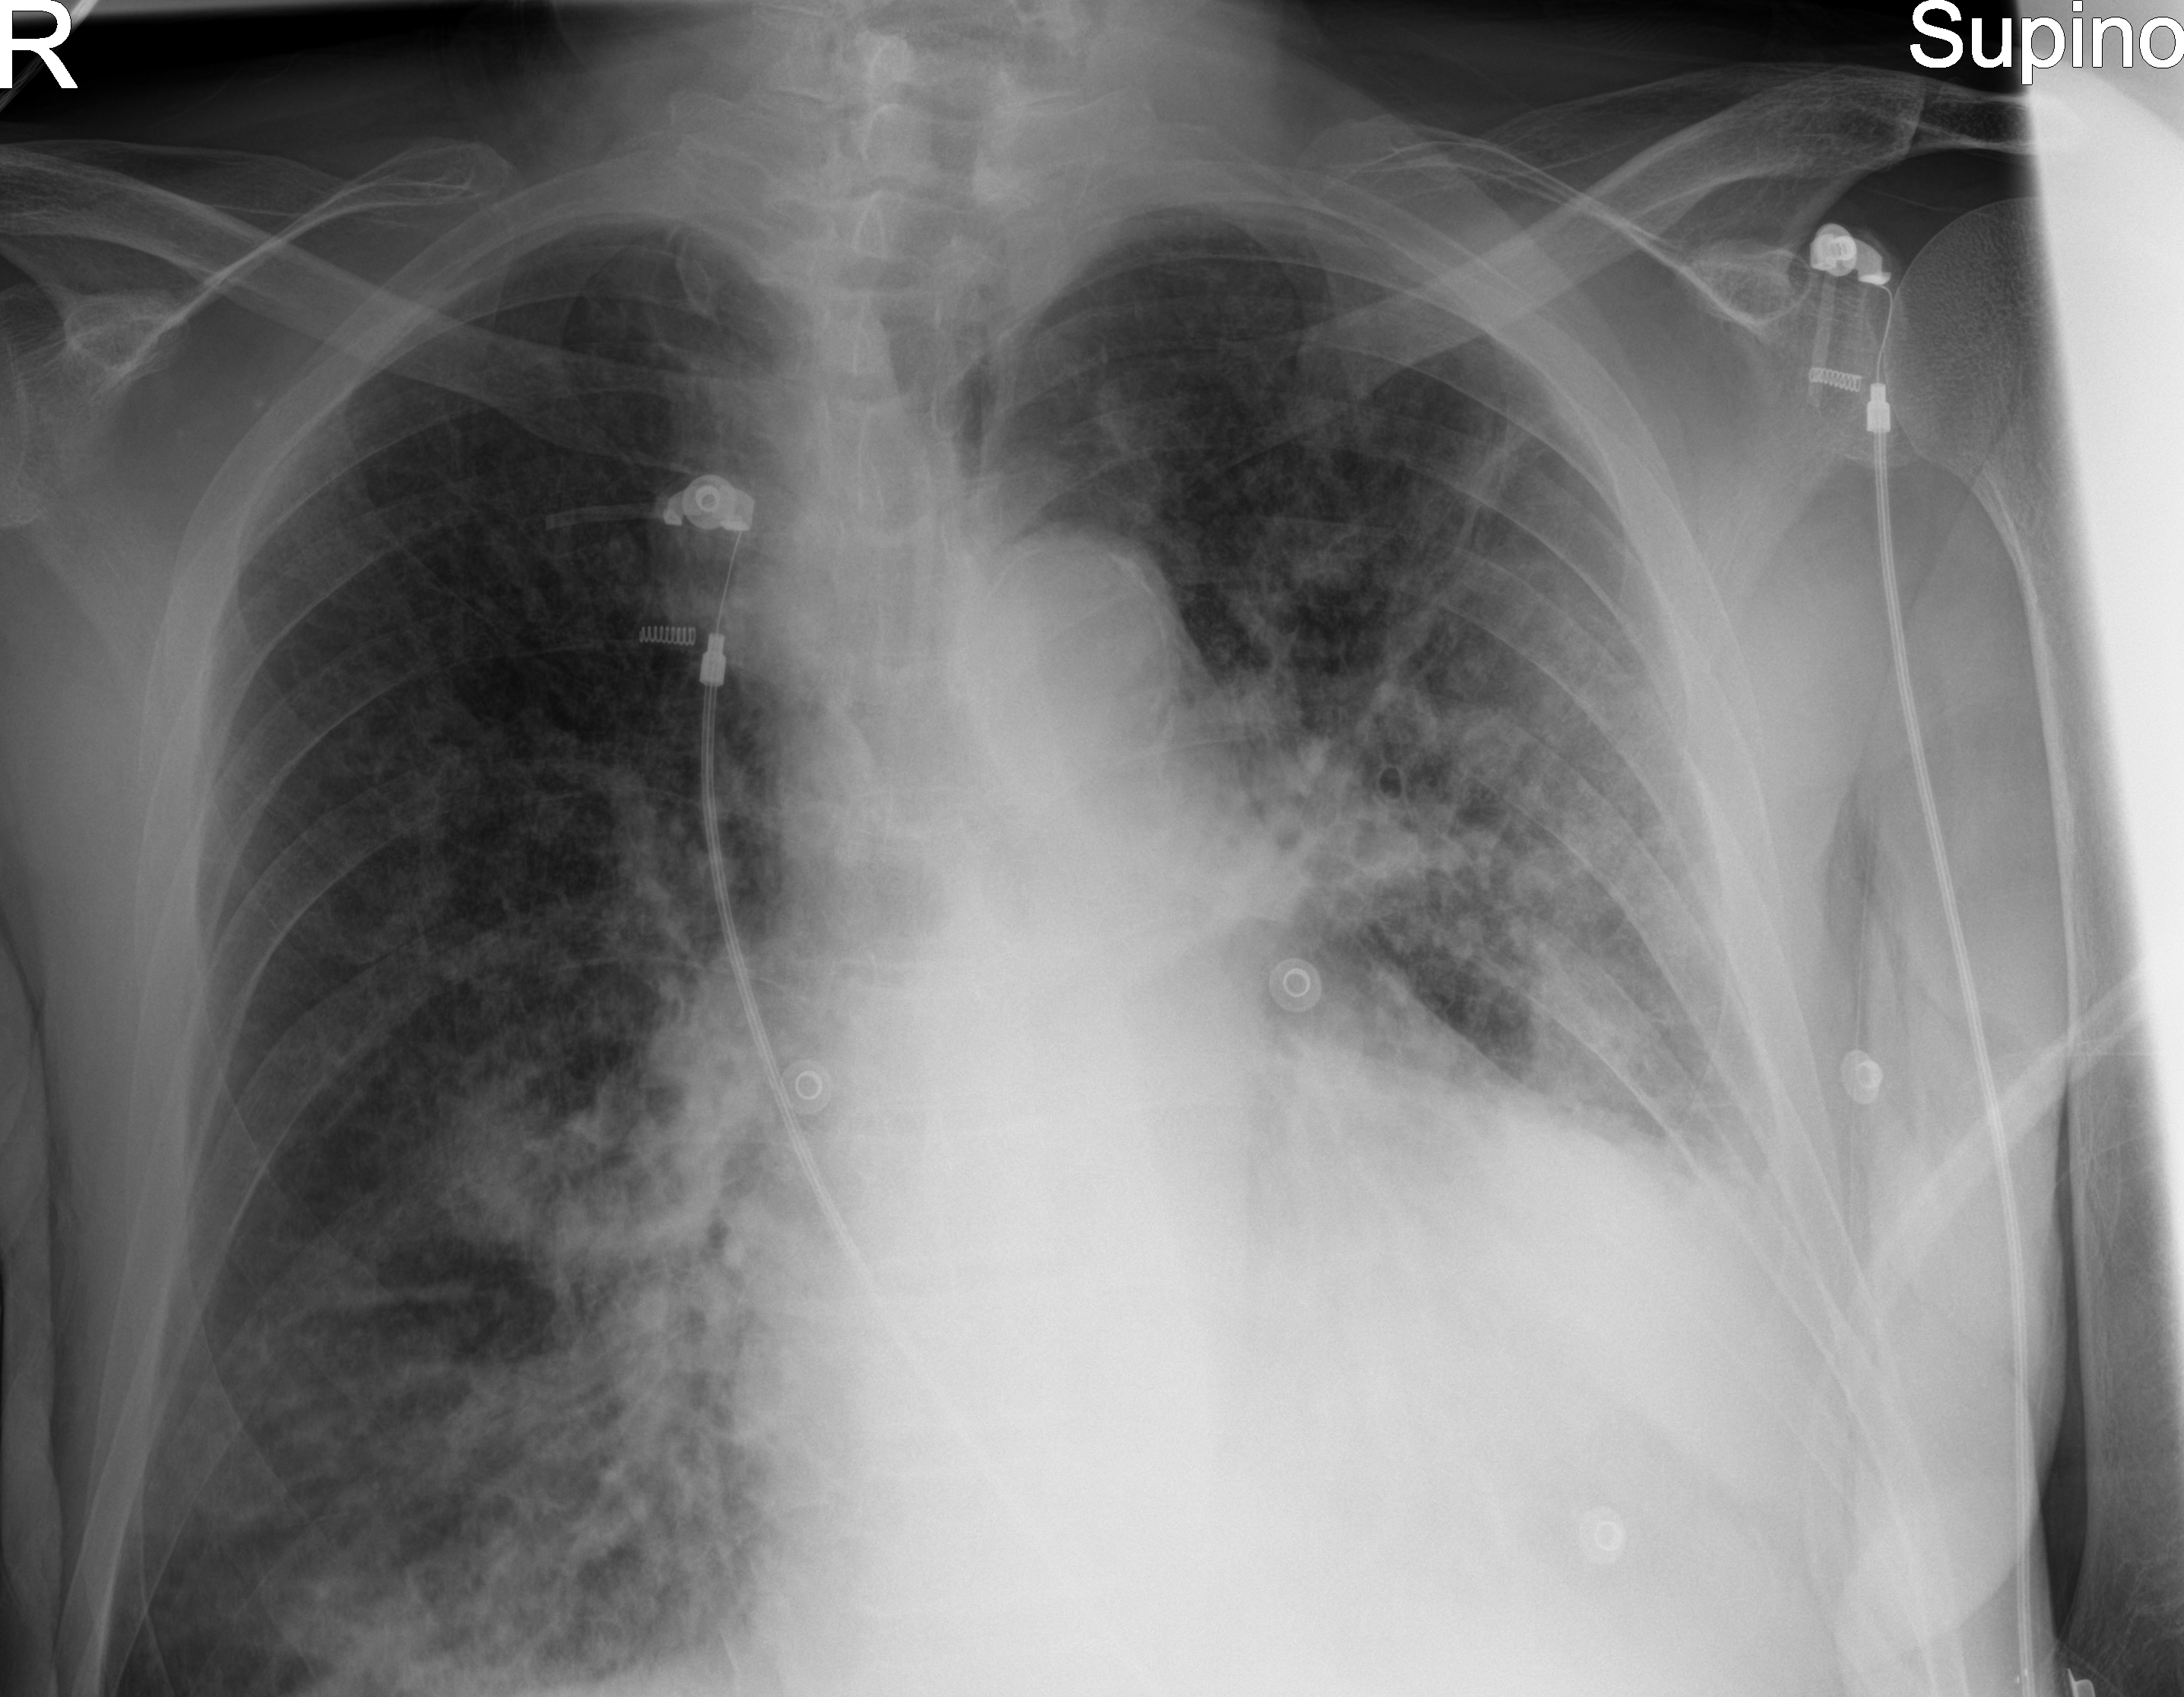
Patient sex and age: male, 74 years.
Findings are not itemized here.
This is a chest radiograph in the anteroposterior (AP) projection.
The patient's COVID-19 swab test came back positive.